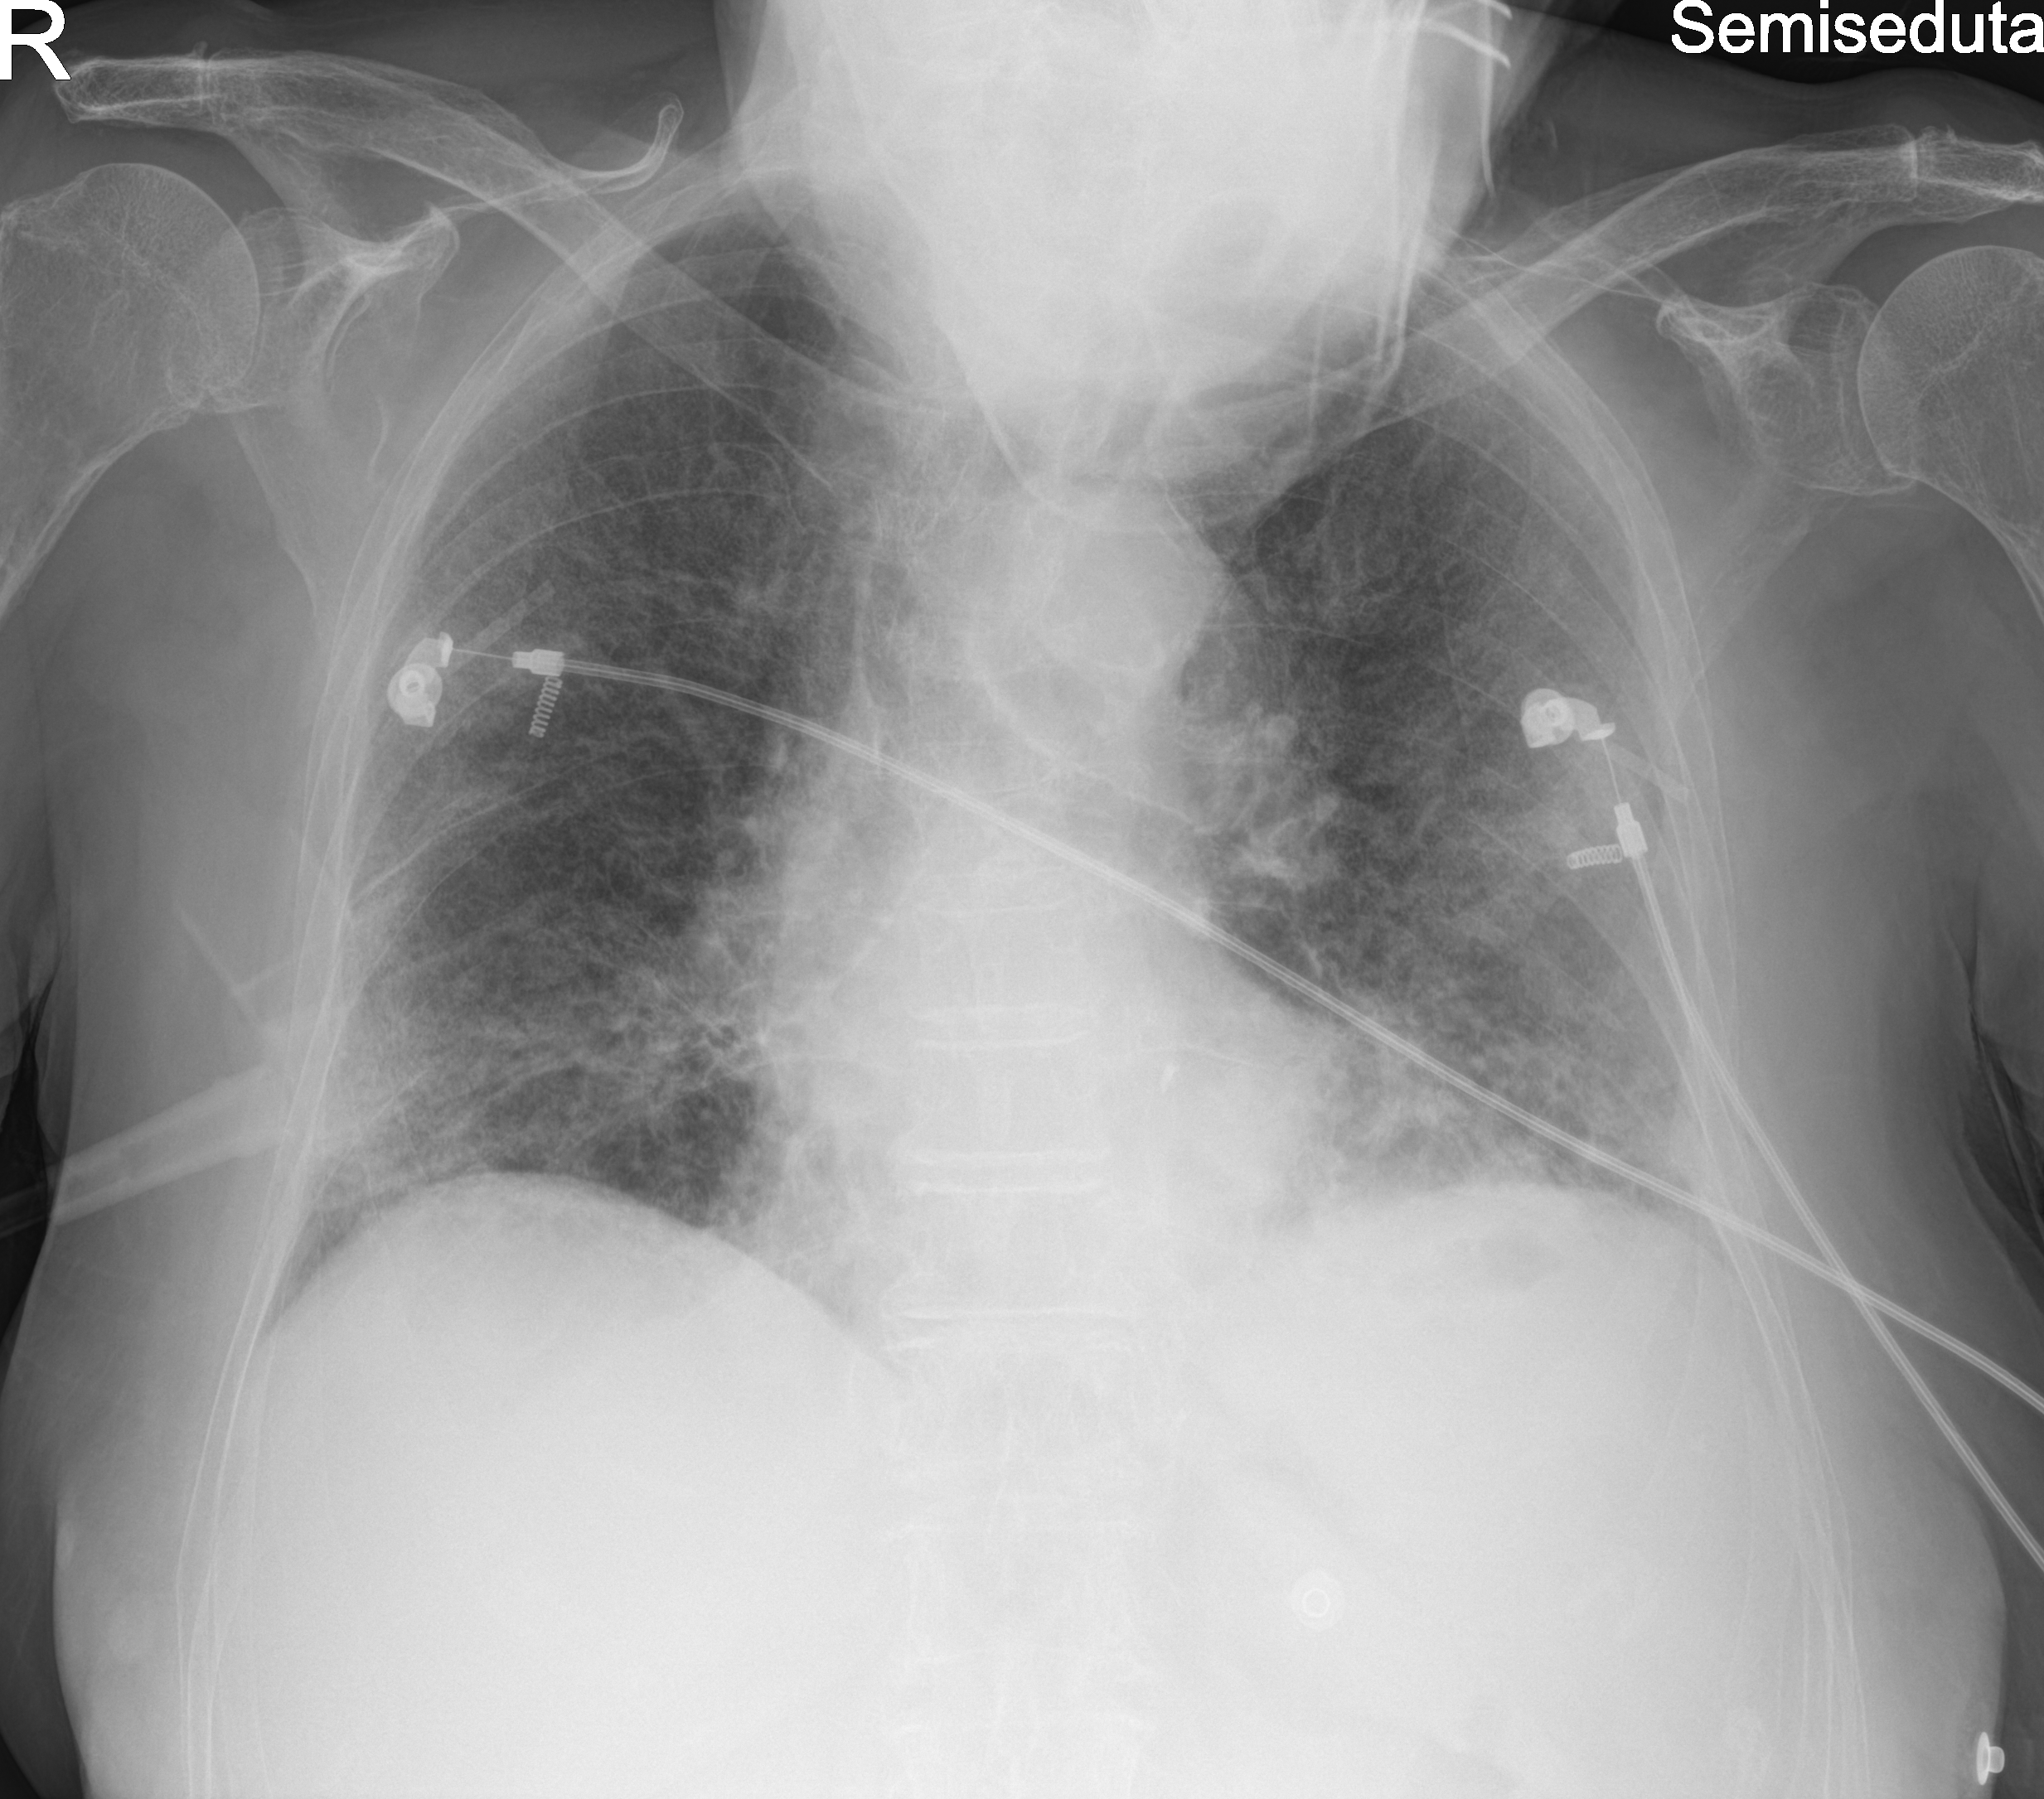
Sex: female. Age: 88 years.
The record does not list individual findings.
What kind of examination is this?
This is a chest radiograph in the anteroposterior (AP) projection.
The patient's COVID-19 swab test came back positive.